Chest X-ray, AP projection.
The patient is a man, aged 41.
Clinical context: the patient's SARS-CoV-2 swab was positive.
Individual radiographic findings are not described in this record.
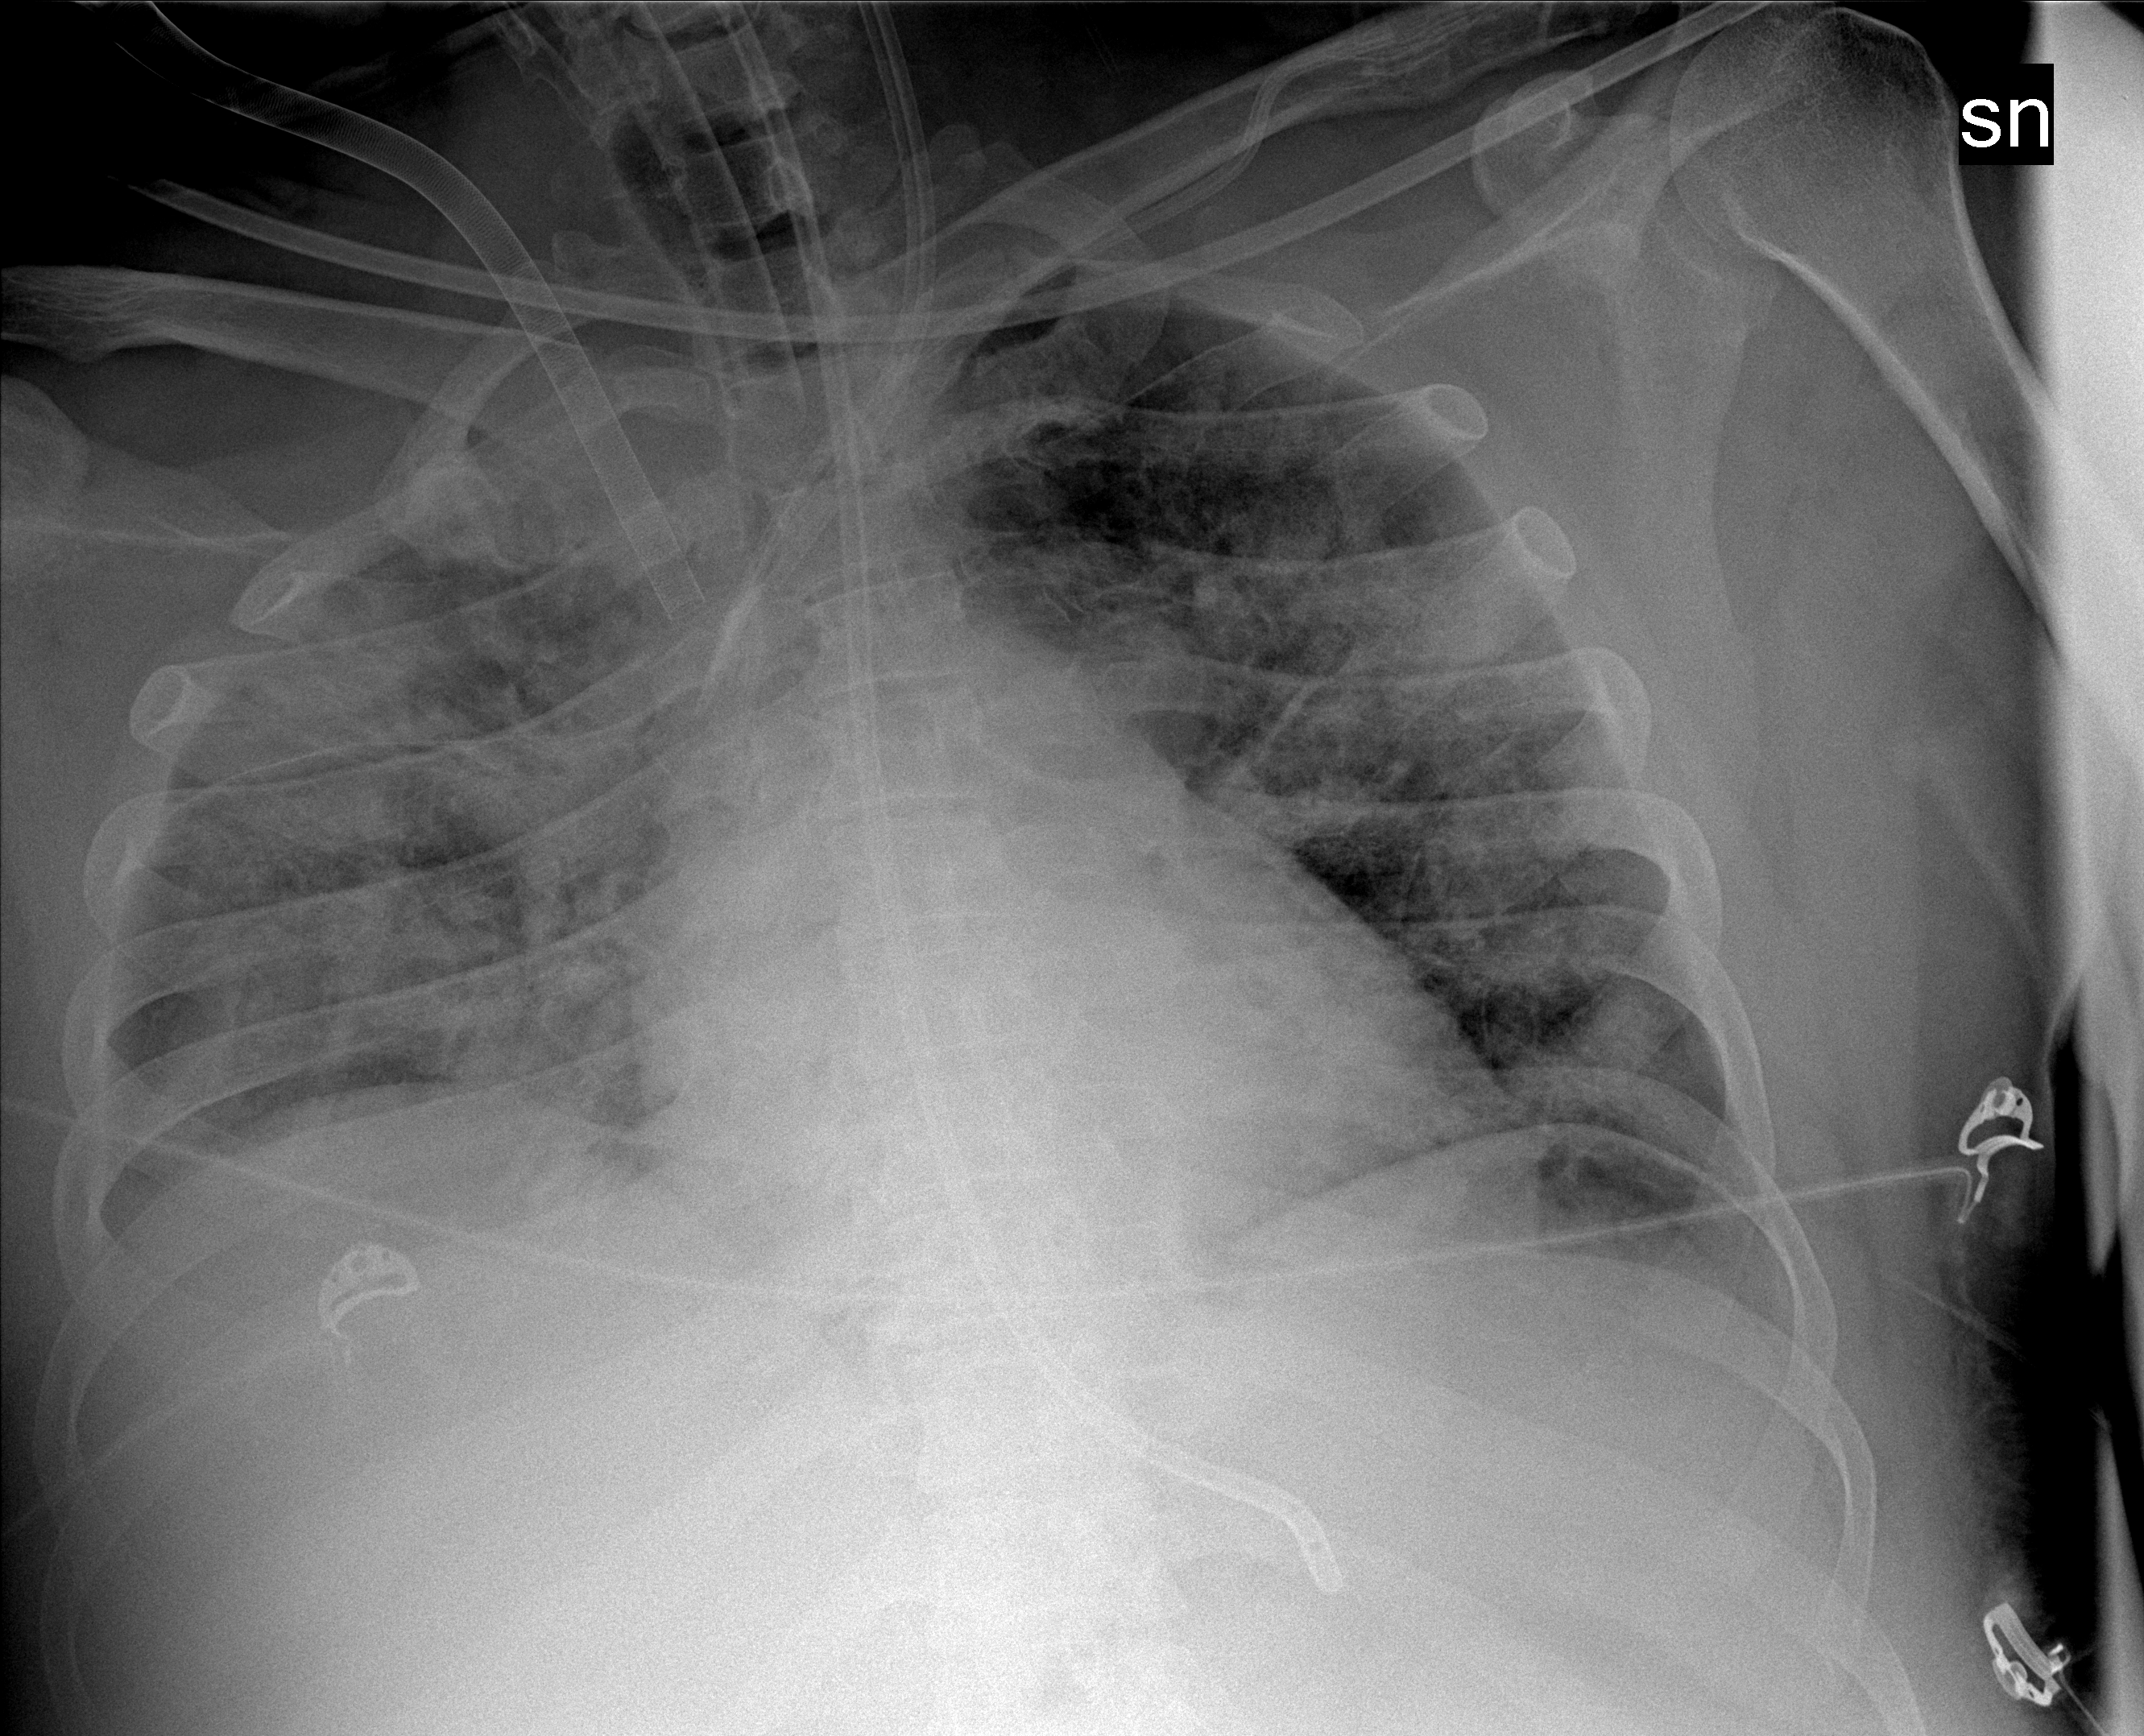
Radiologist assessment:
Abnormal (finding recorded).